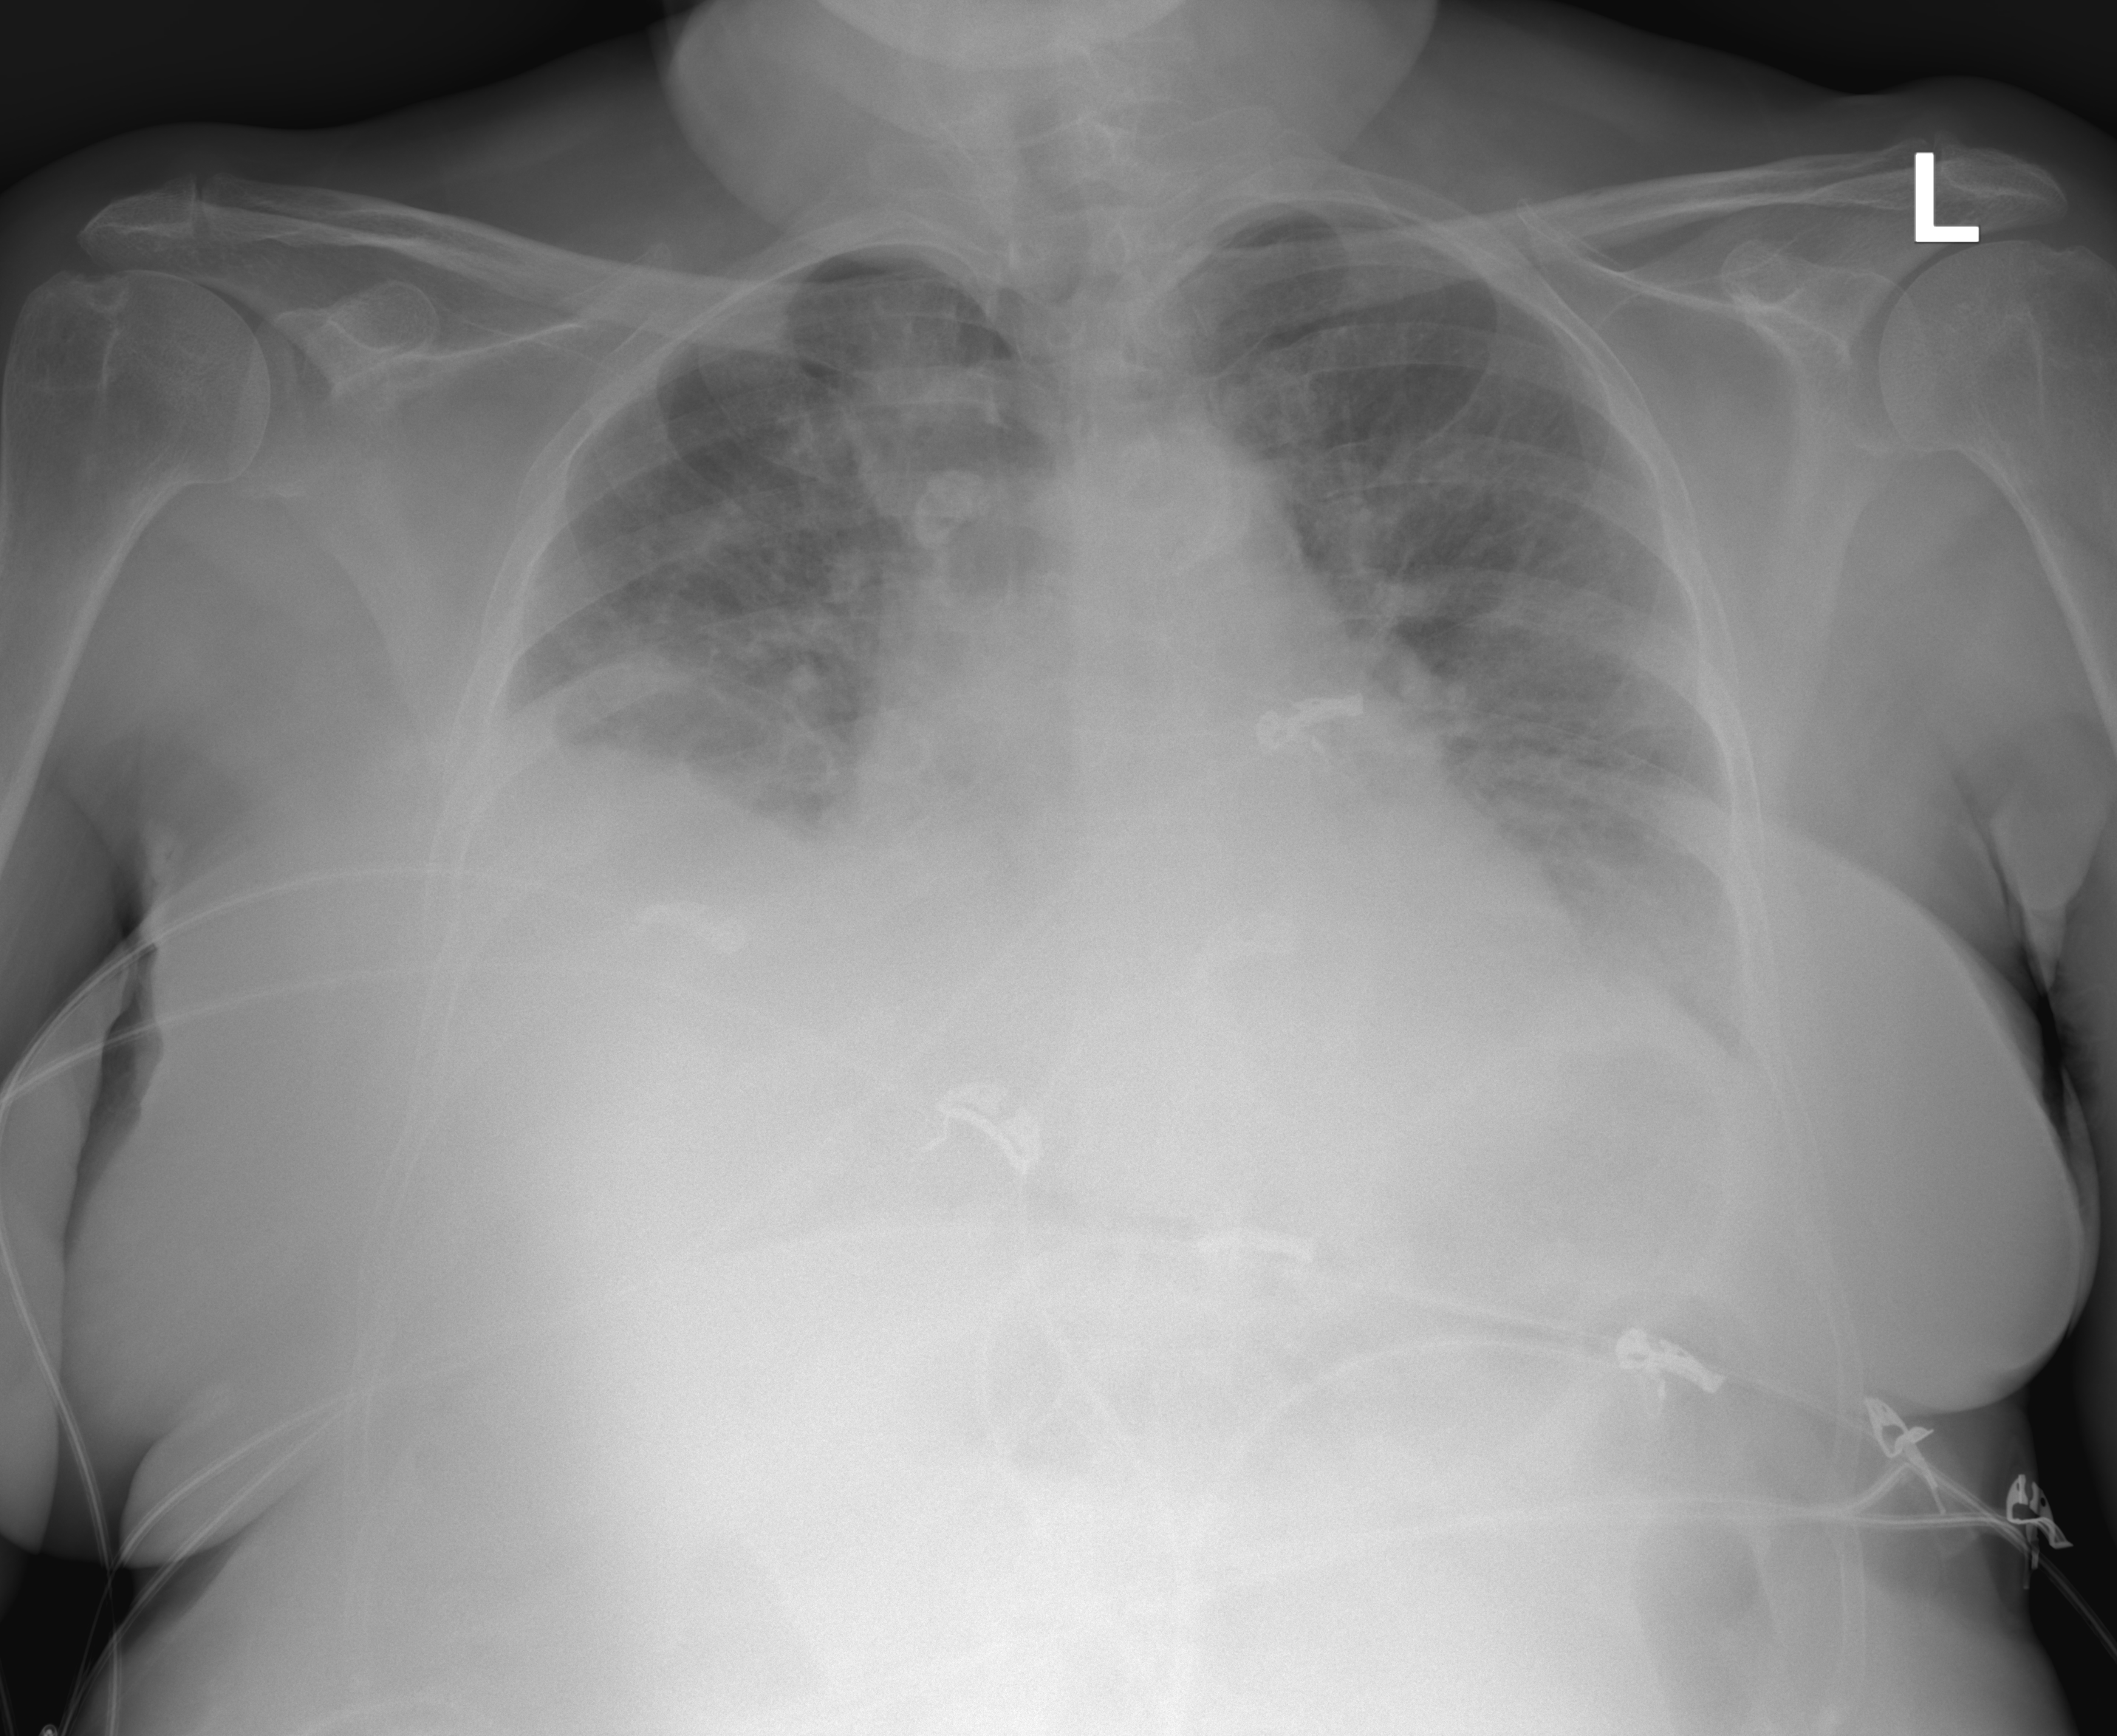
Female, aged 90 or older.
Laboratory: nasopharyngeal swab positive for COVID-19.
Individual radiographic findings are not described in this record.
This is a chest radiograph in the AP projection.
The examination was classed as showing a radiological finding.